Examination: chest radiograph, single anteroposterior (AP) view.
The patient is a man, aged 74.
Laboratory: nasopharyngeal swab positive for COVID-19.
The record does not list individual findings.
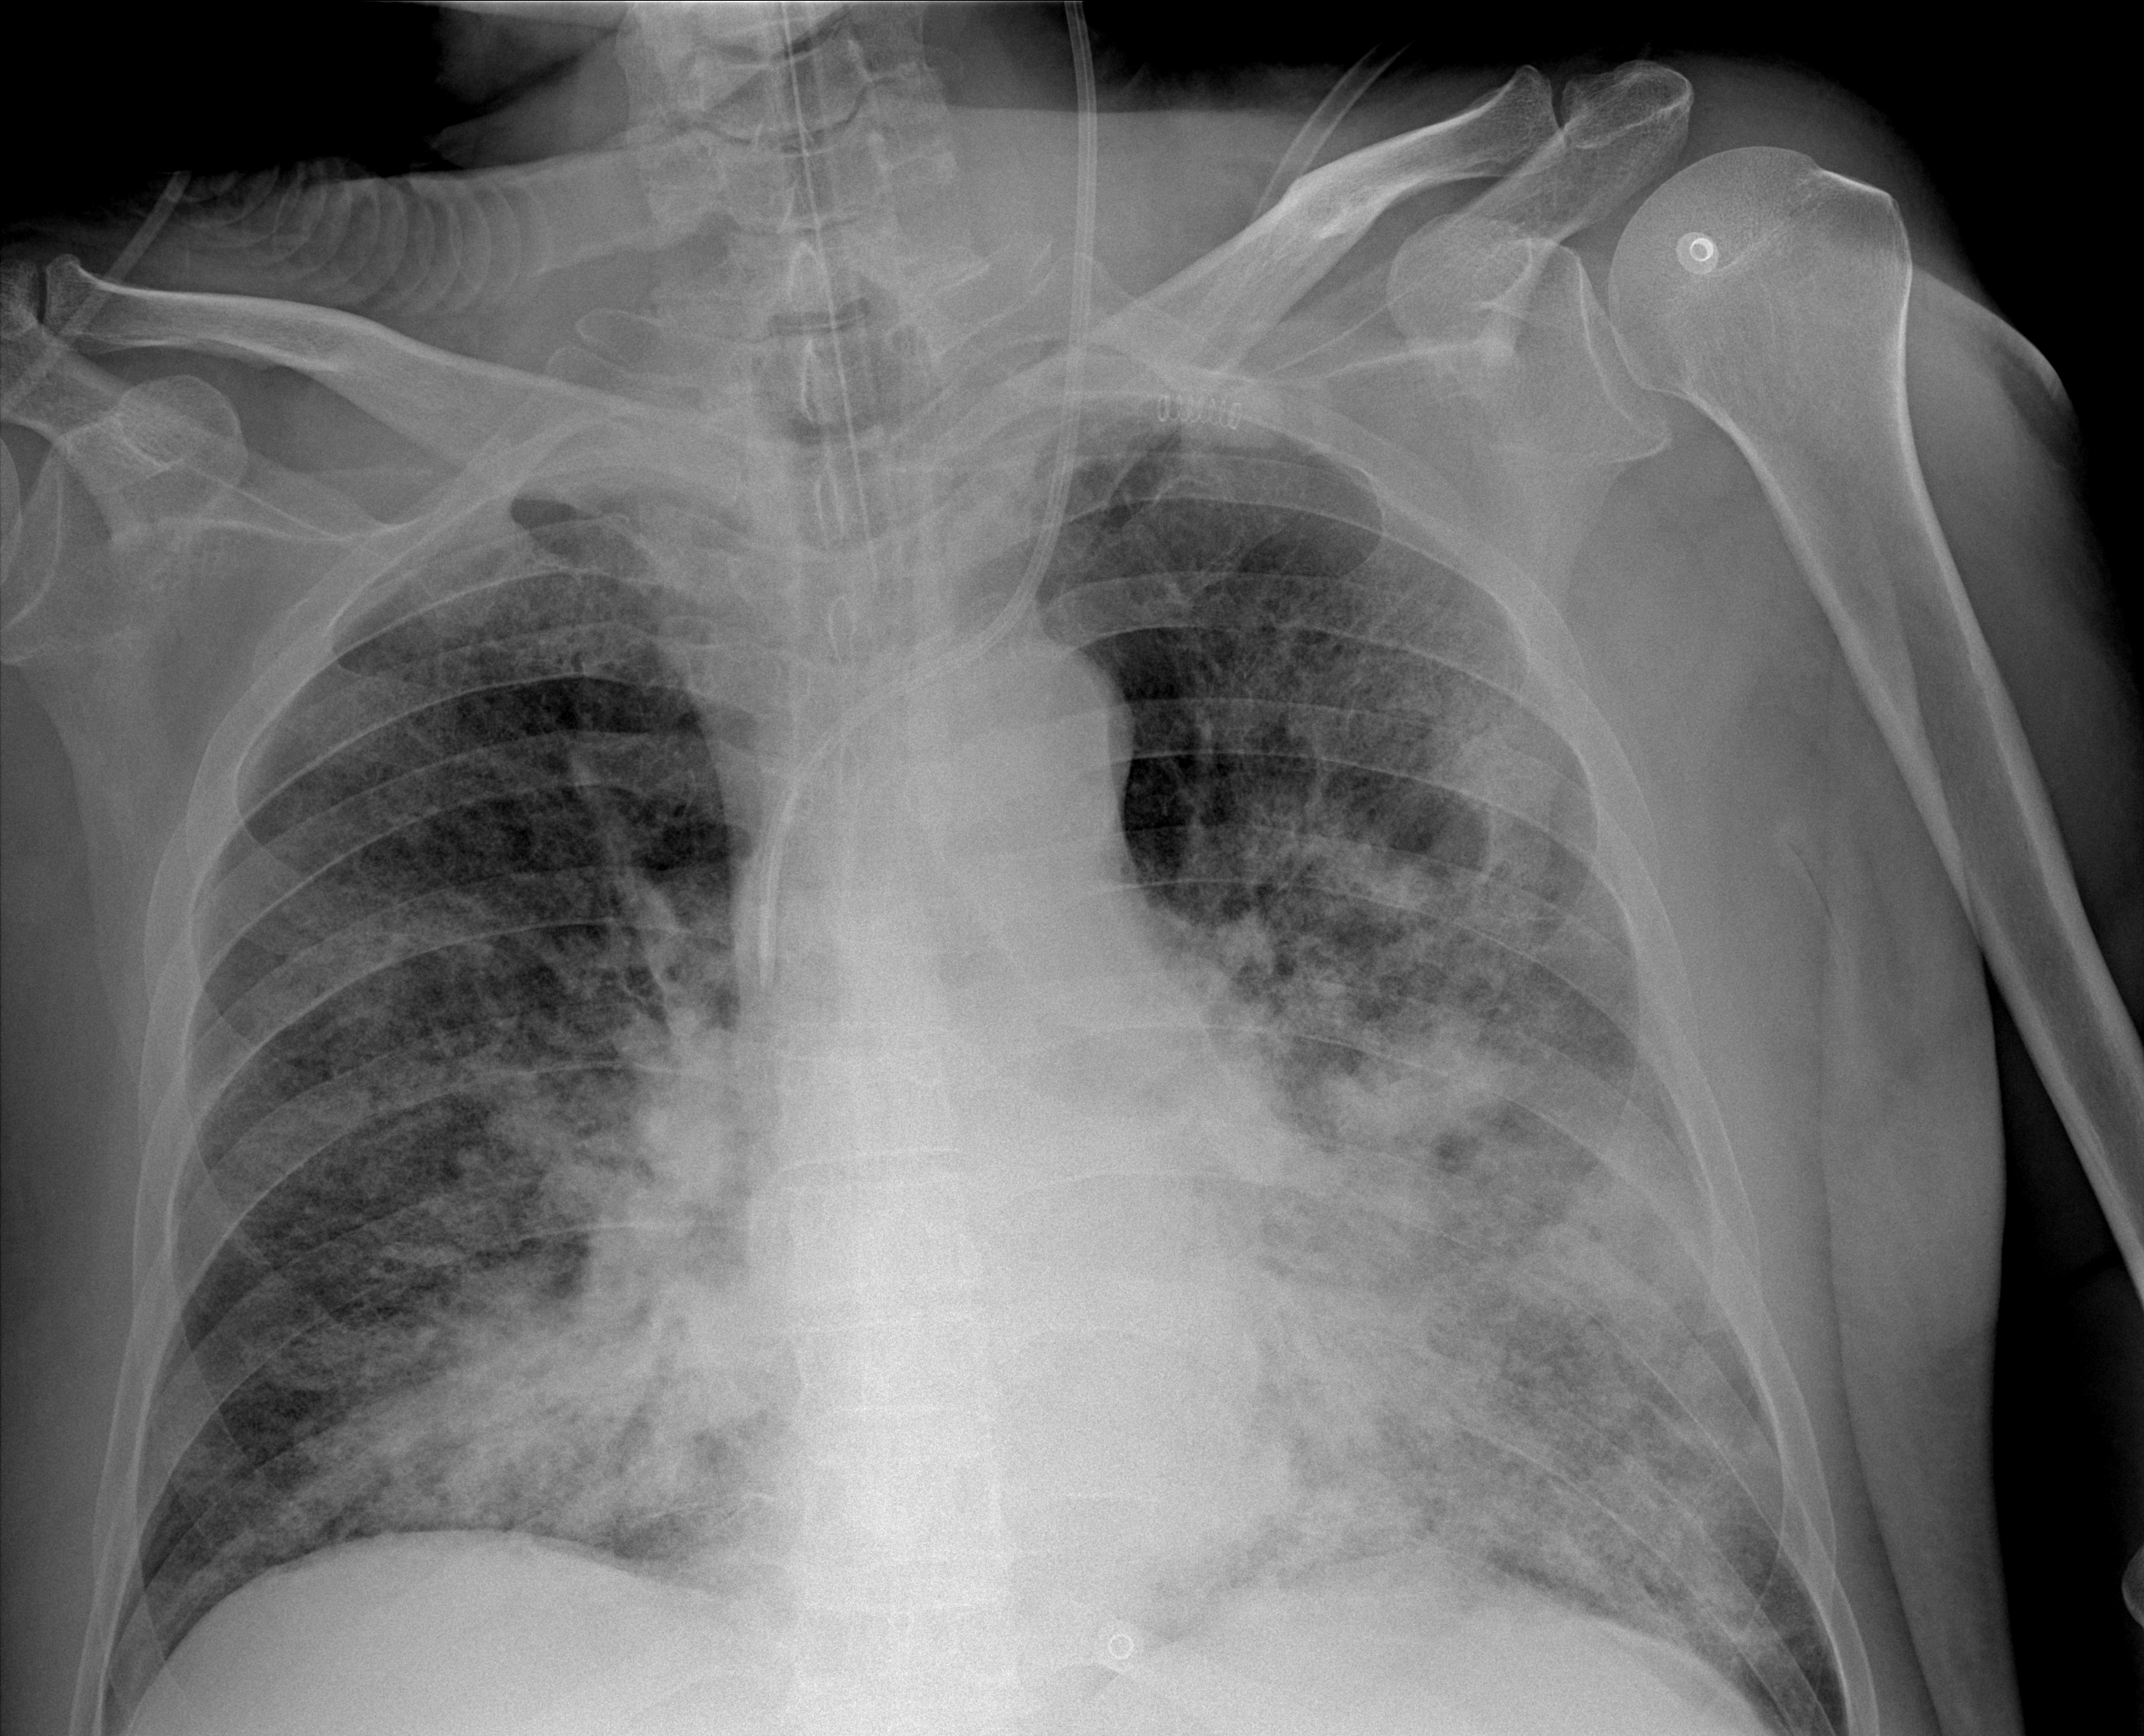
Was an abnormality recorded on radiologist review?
Yes. Radiologists classed the examination as showing a radiological finding.